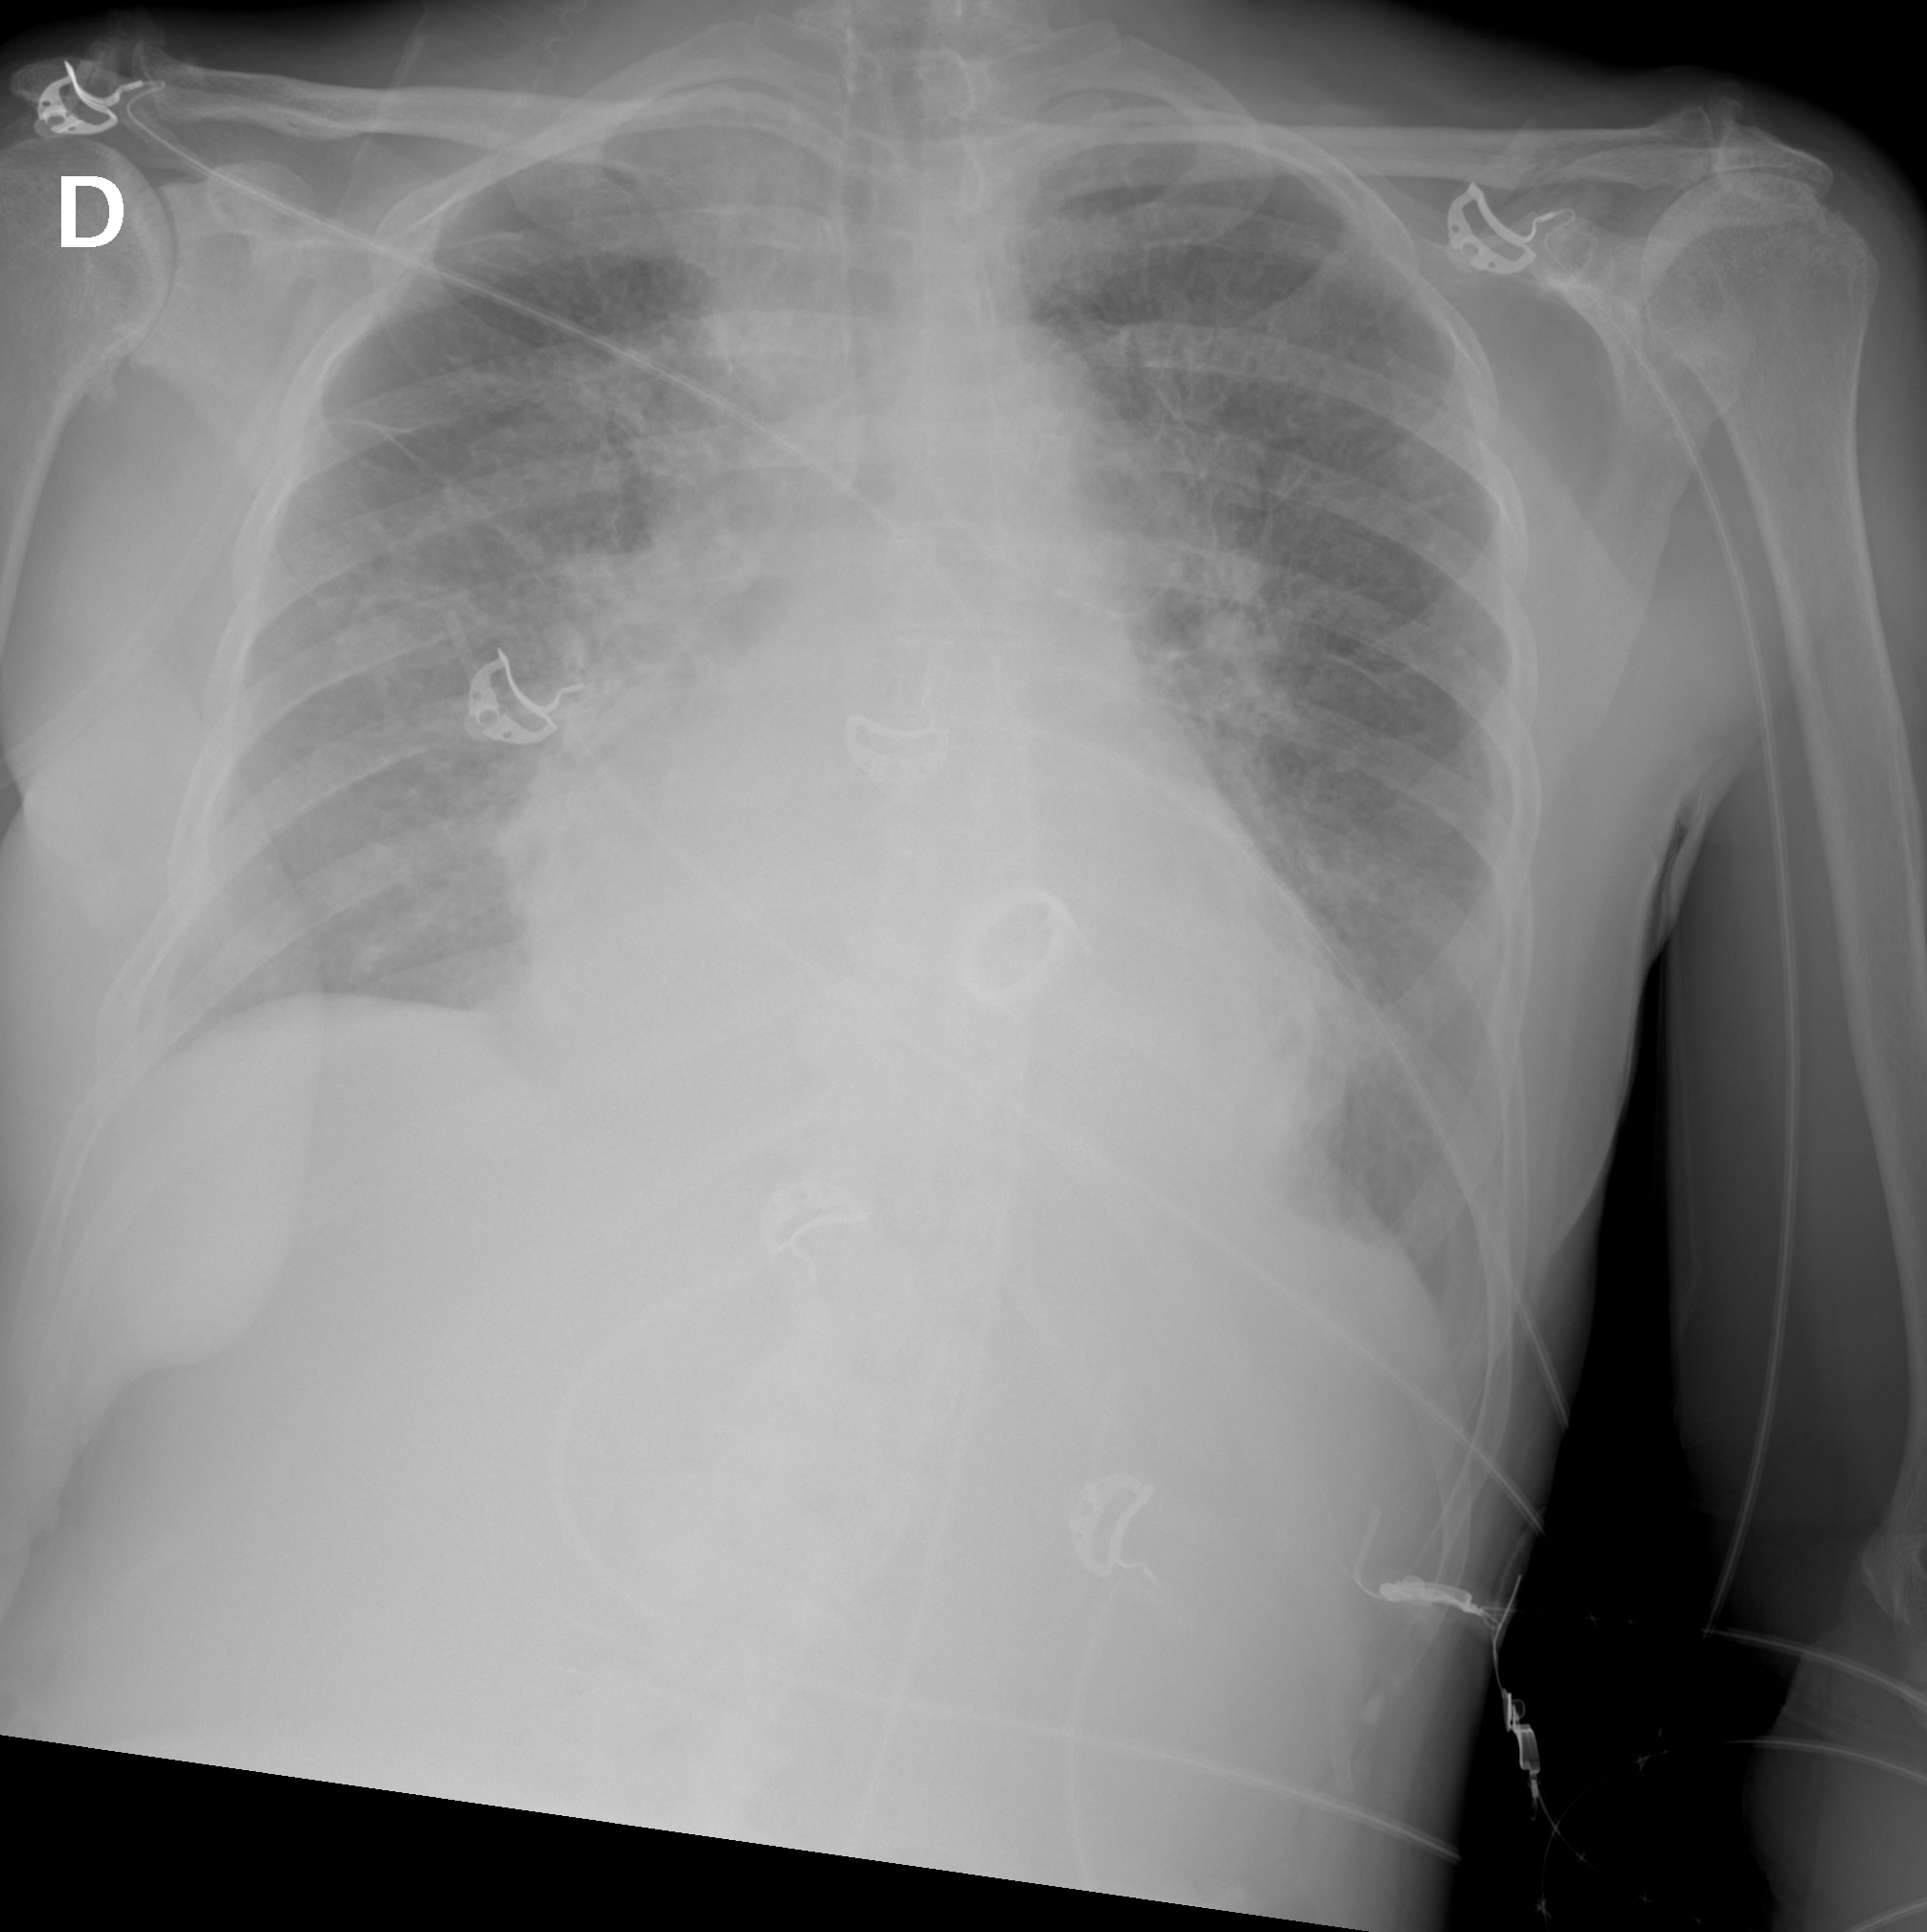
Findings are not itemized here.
CXR, AP (anteroposterior).
Laboratory testing of a nasopharyngeal swab was positive for SARS-CoV-2.